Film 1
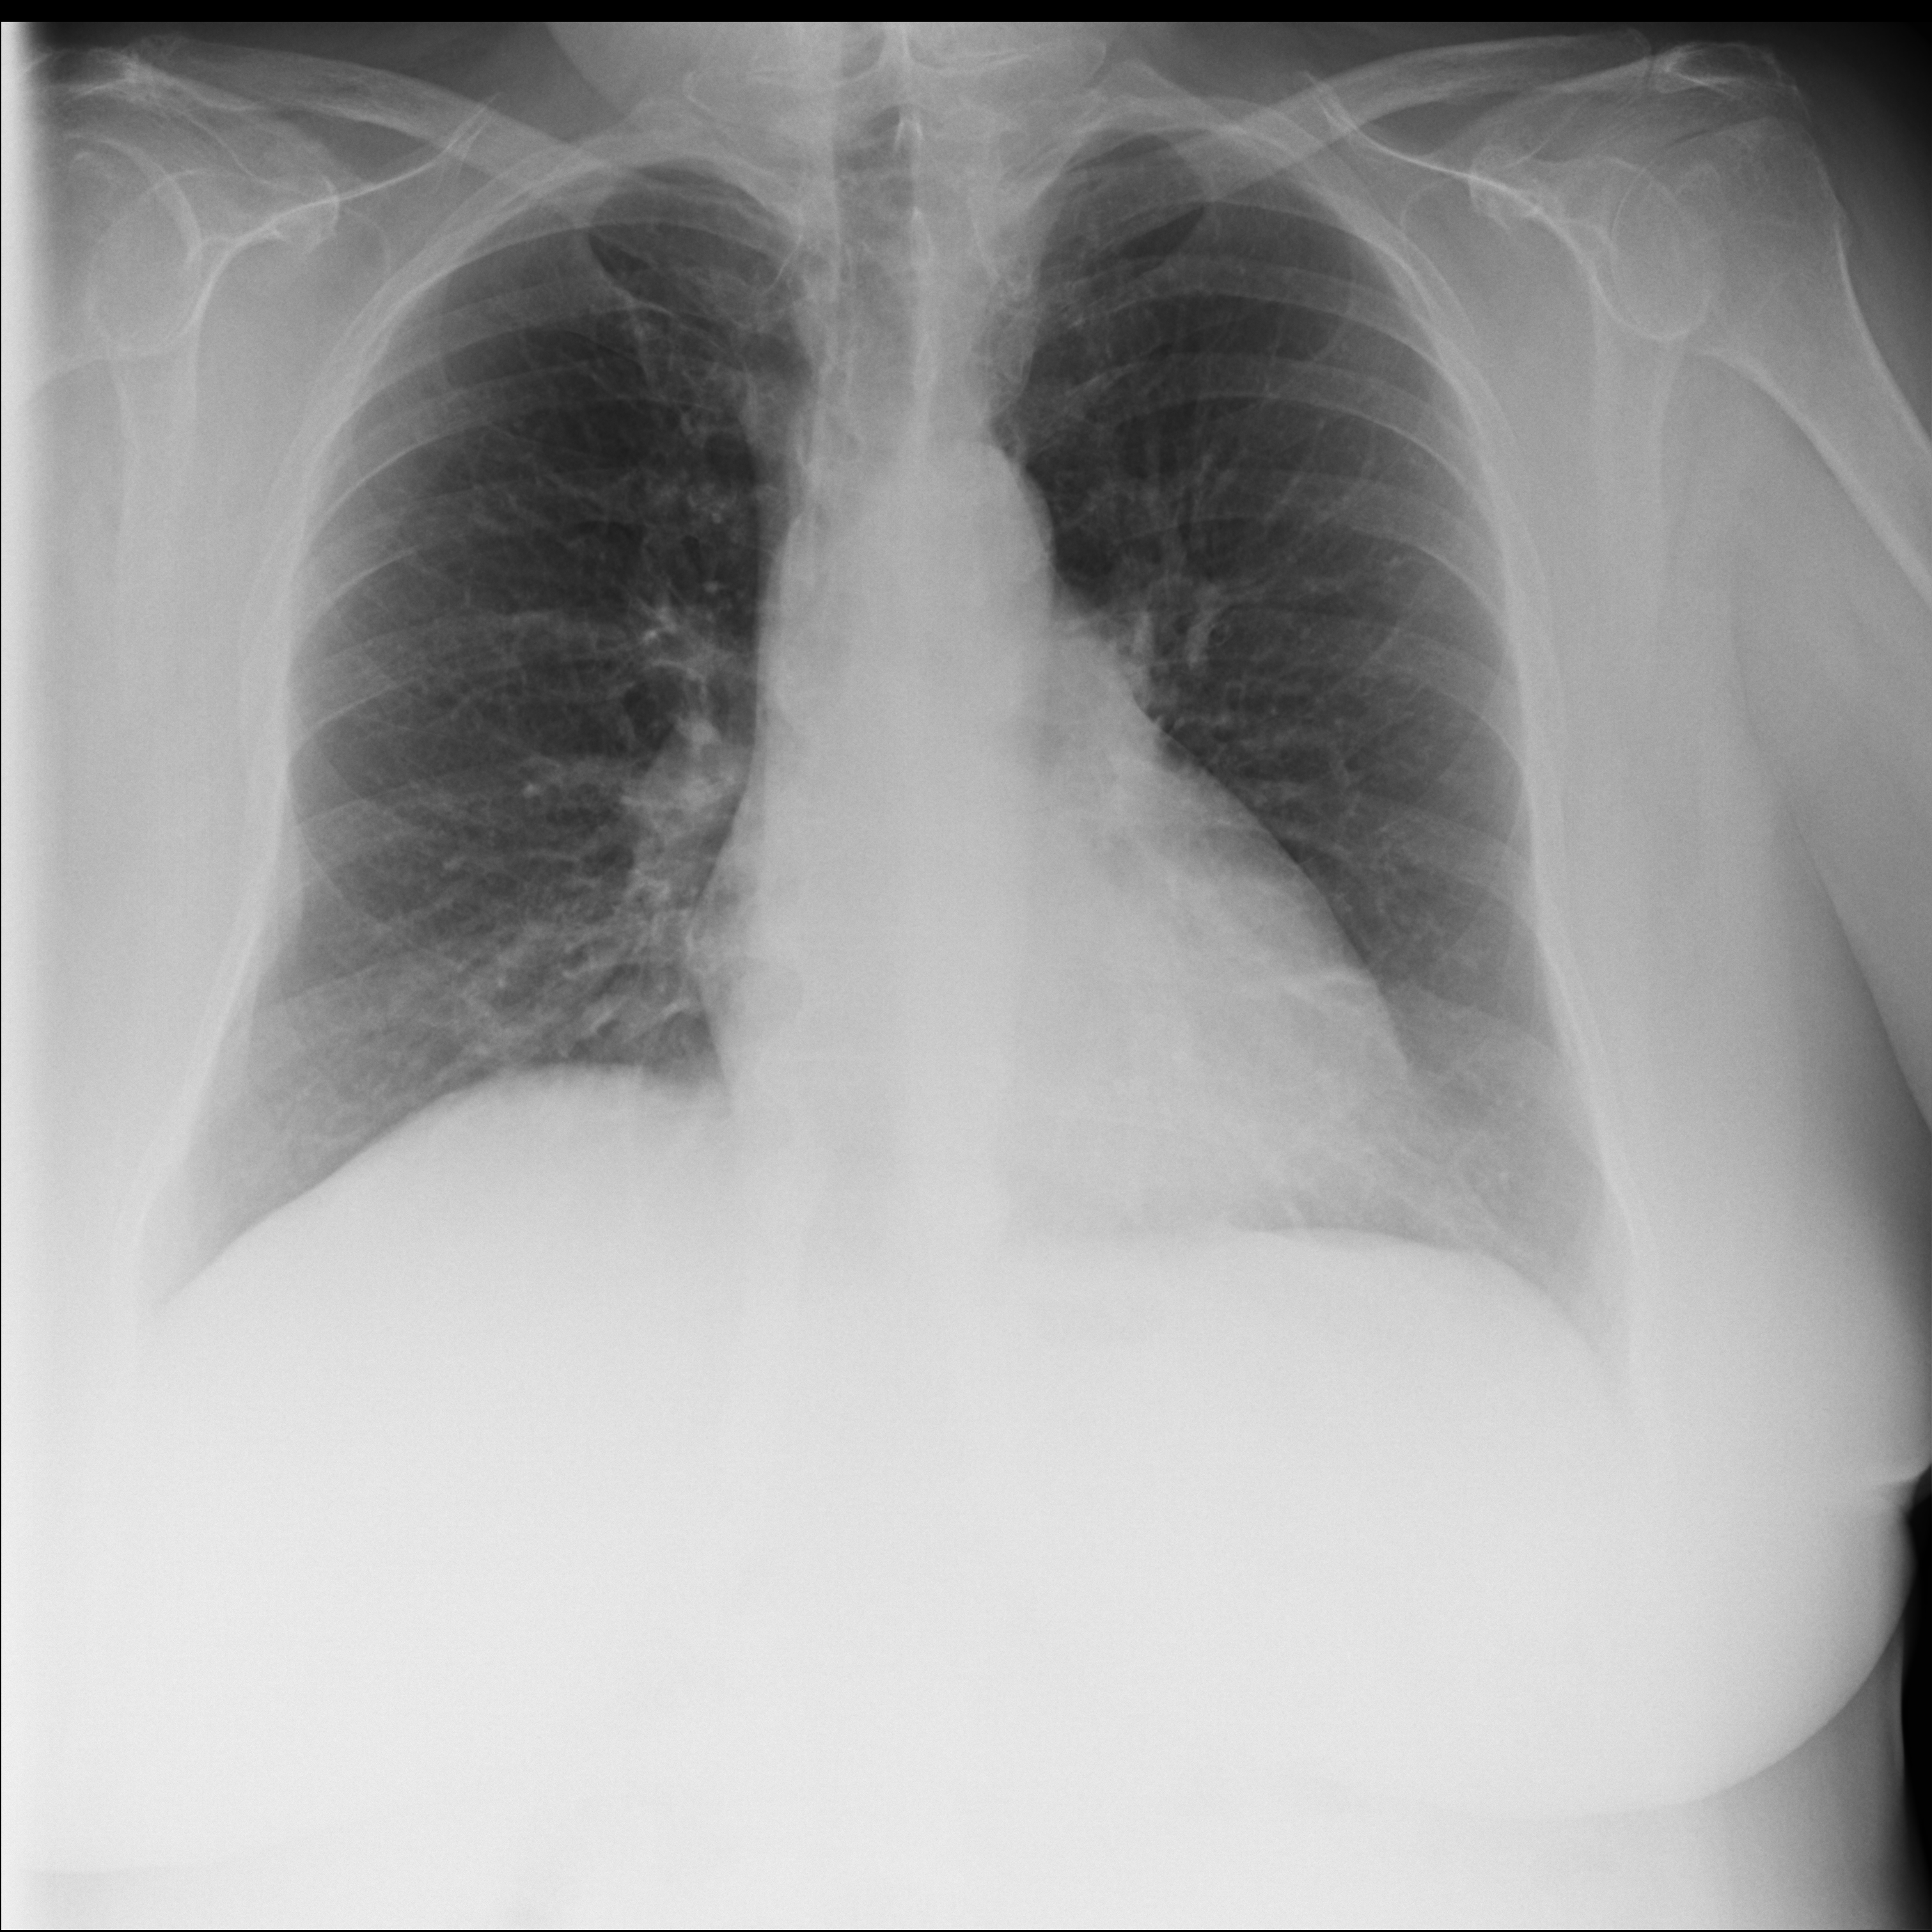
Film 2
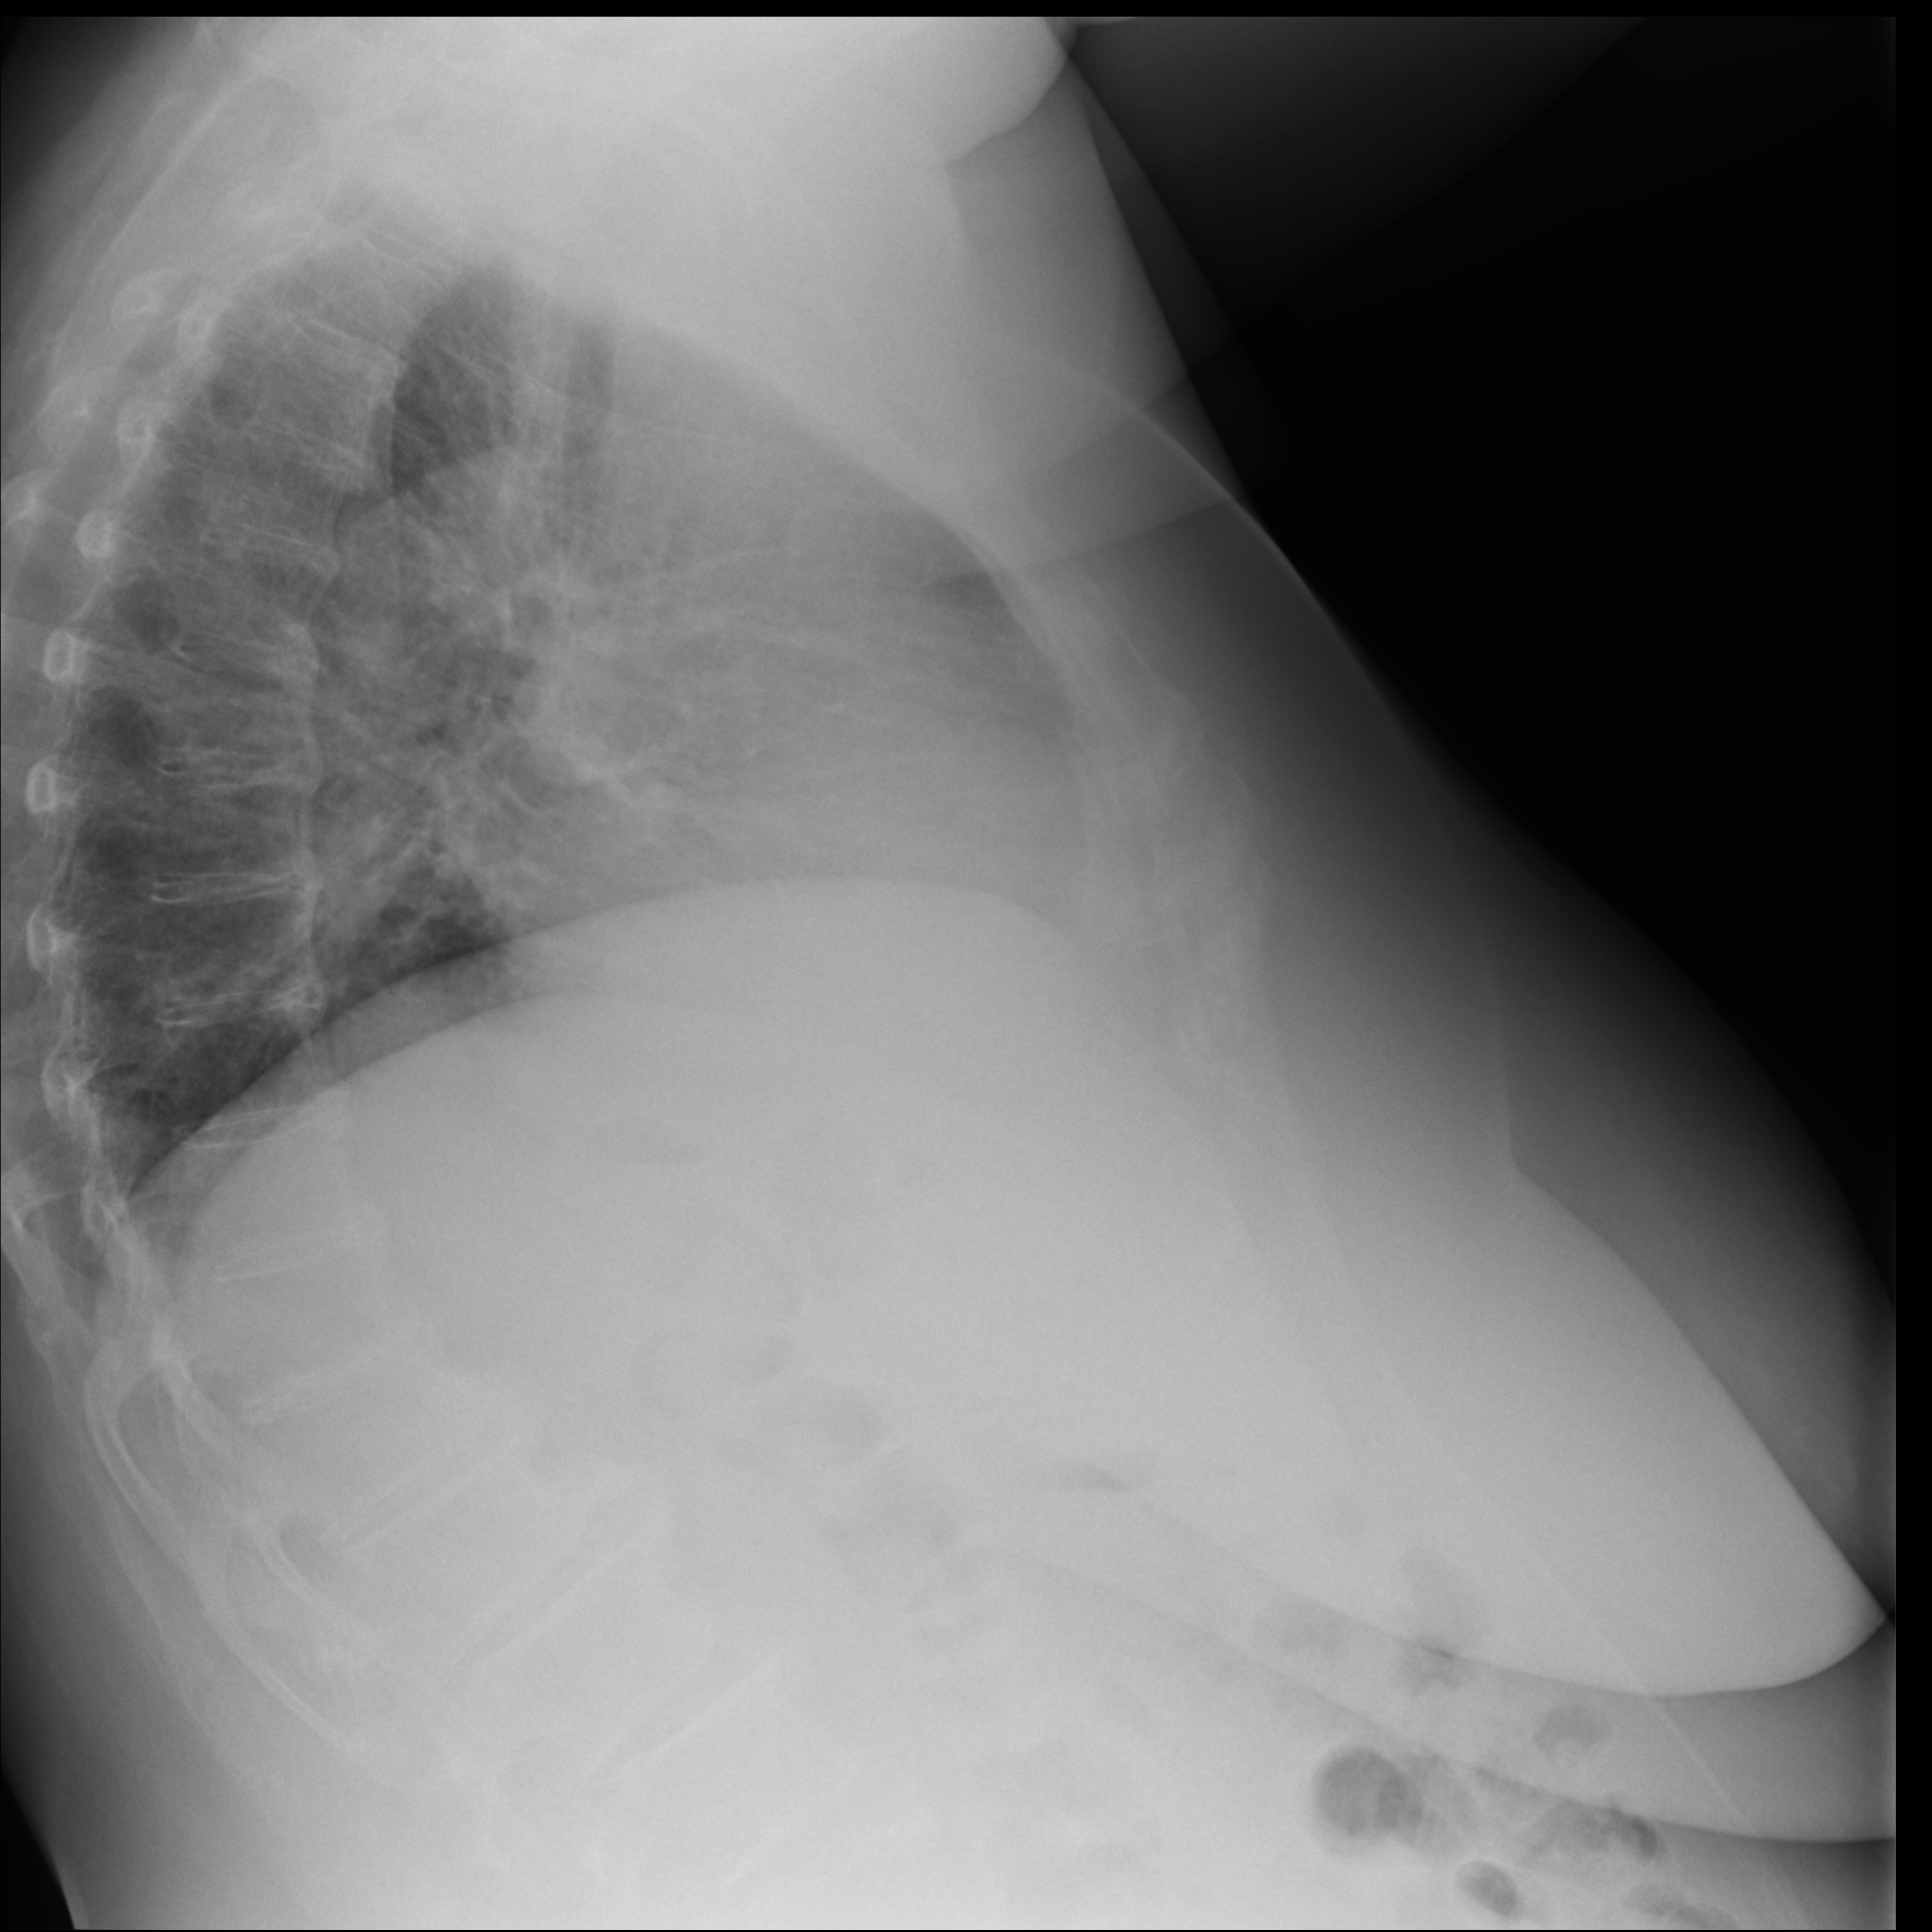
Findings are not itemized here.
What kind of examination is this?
Chest radiographs from one examination: PA (Film 1), lateral (Film 2).
Laboratory testing of a nasopharyngeal swab was negative for SARS-CoV-2.
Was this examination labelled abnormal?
No. The examination was labelled as showing no apparent lung abnormality.